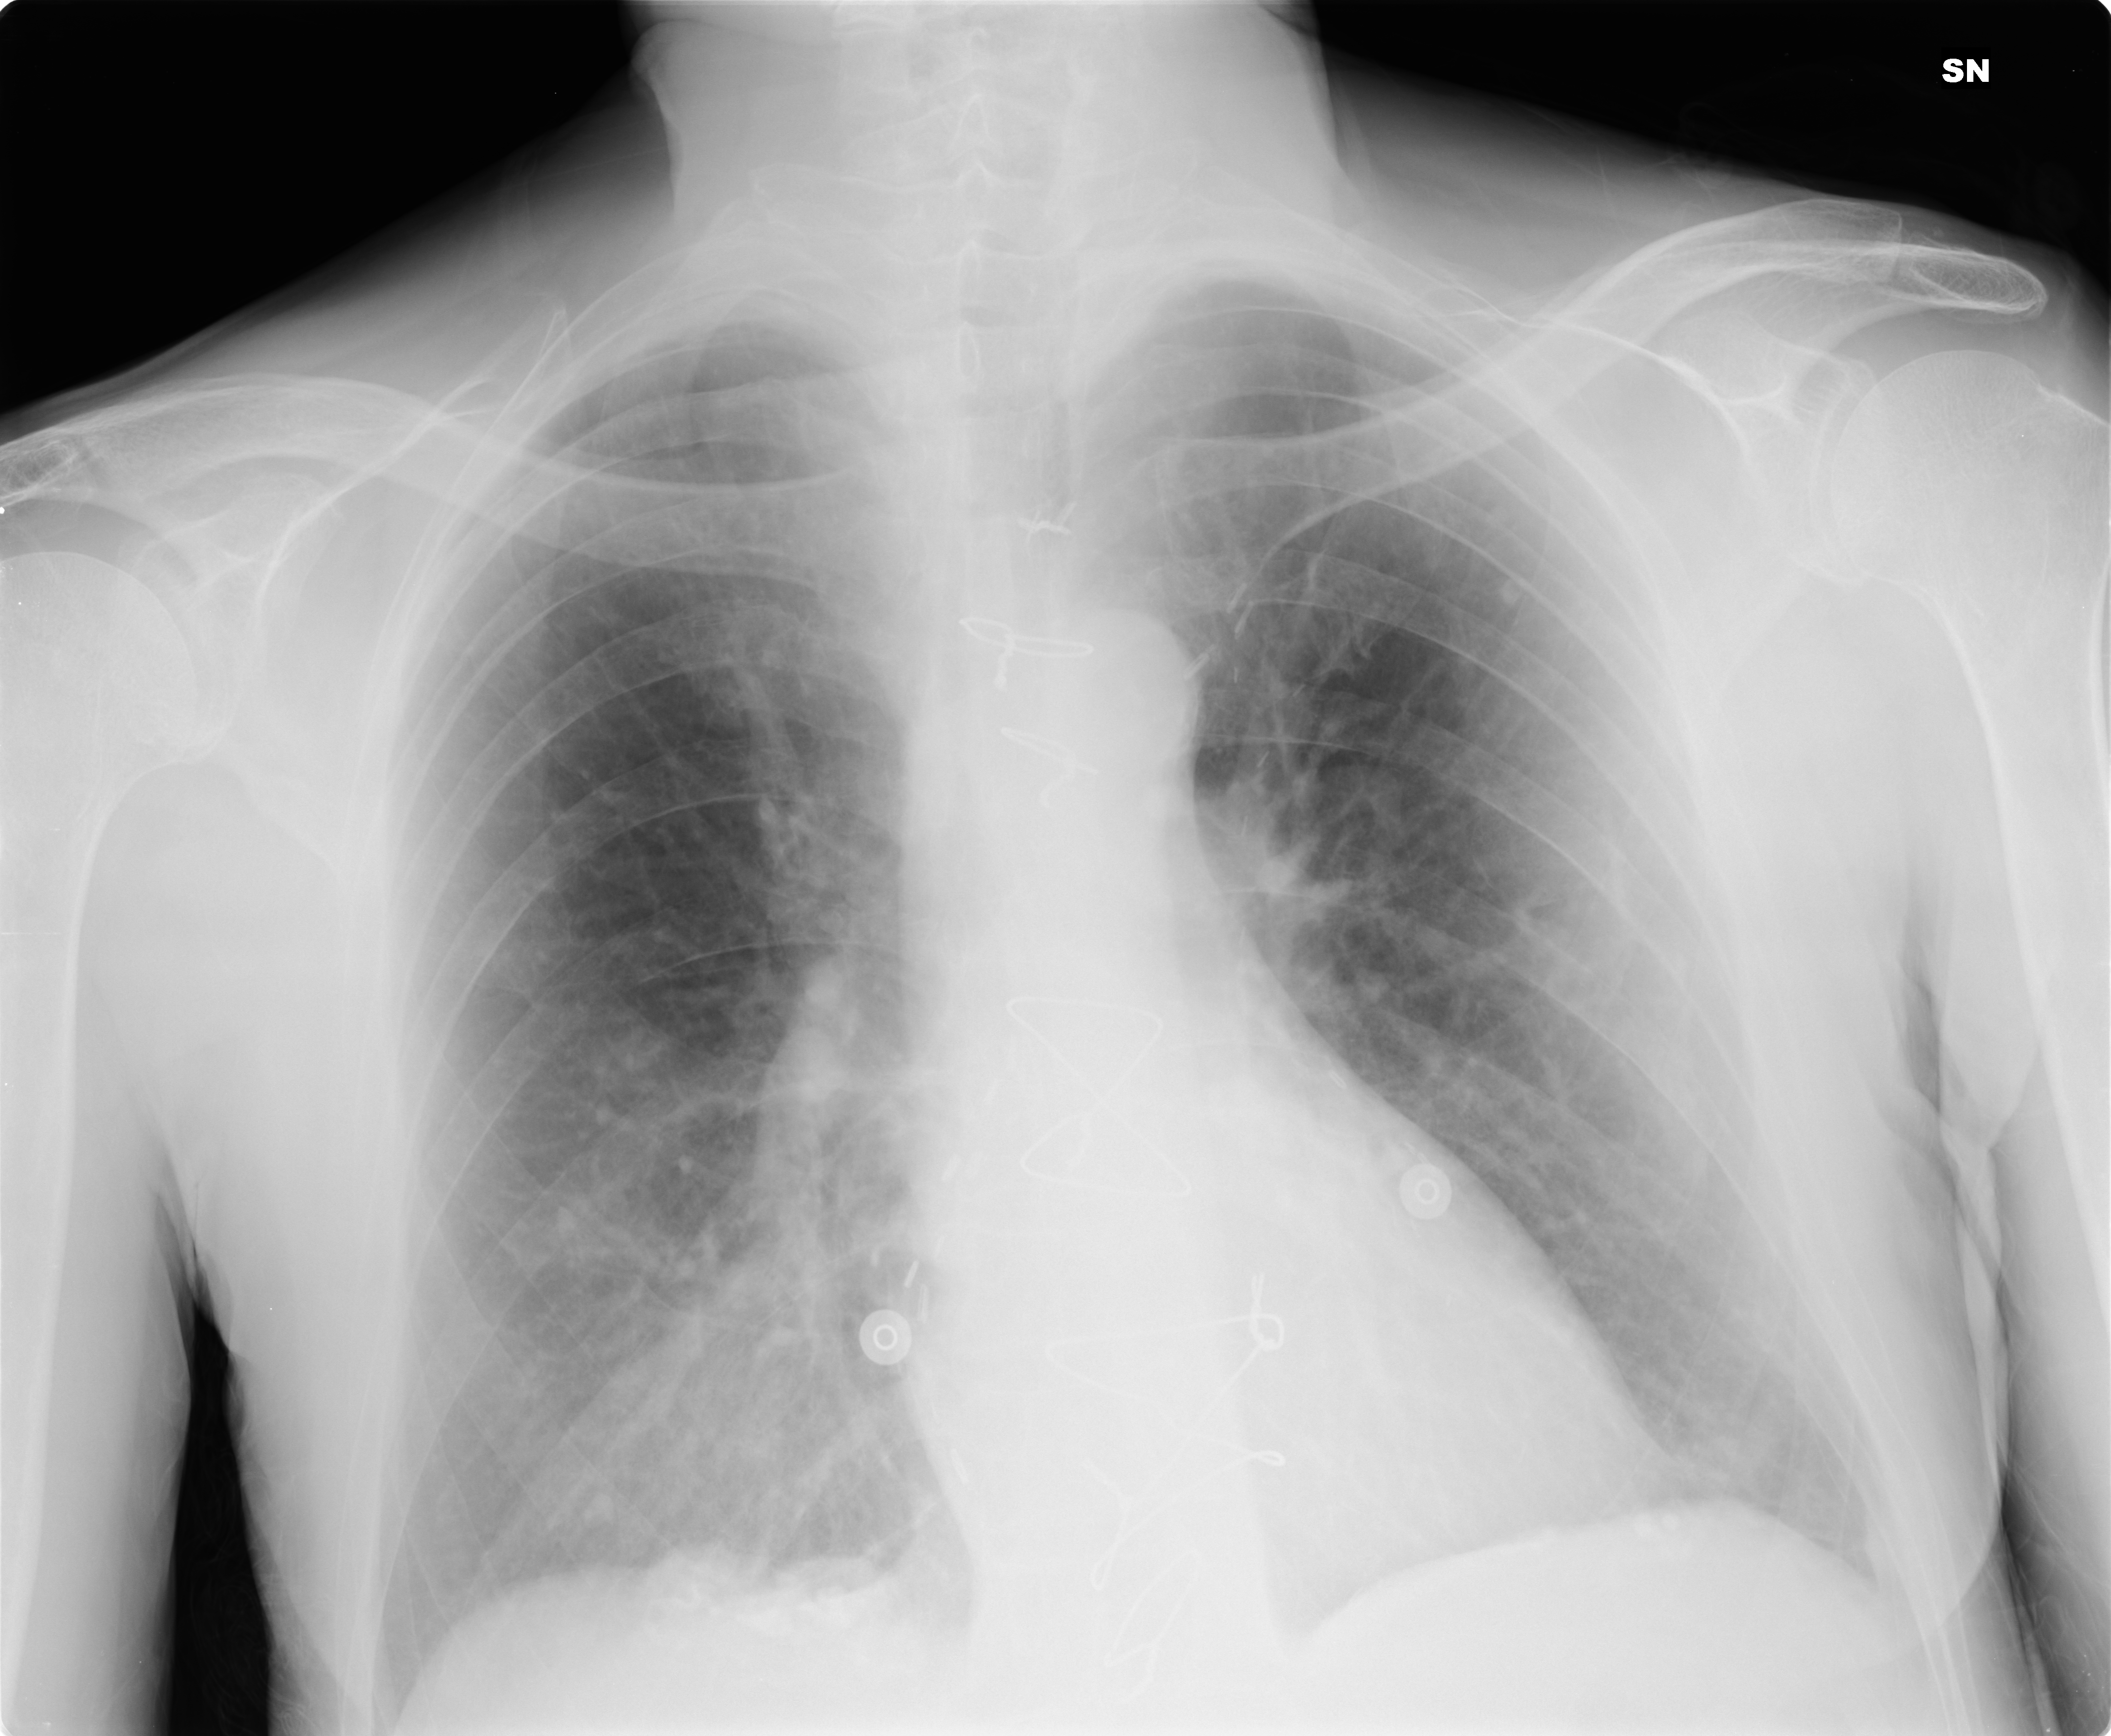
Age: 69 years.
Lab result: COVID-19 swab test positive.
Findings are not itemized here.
{
  "exam": "CXR",
  "sex": "male",
  "radiologist_review": "abnormal (finding recorded)"
}